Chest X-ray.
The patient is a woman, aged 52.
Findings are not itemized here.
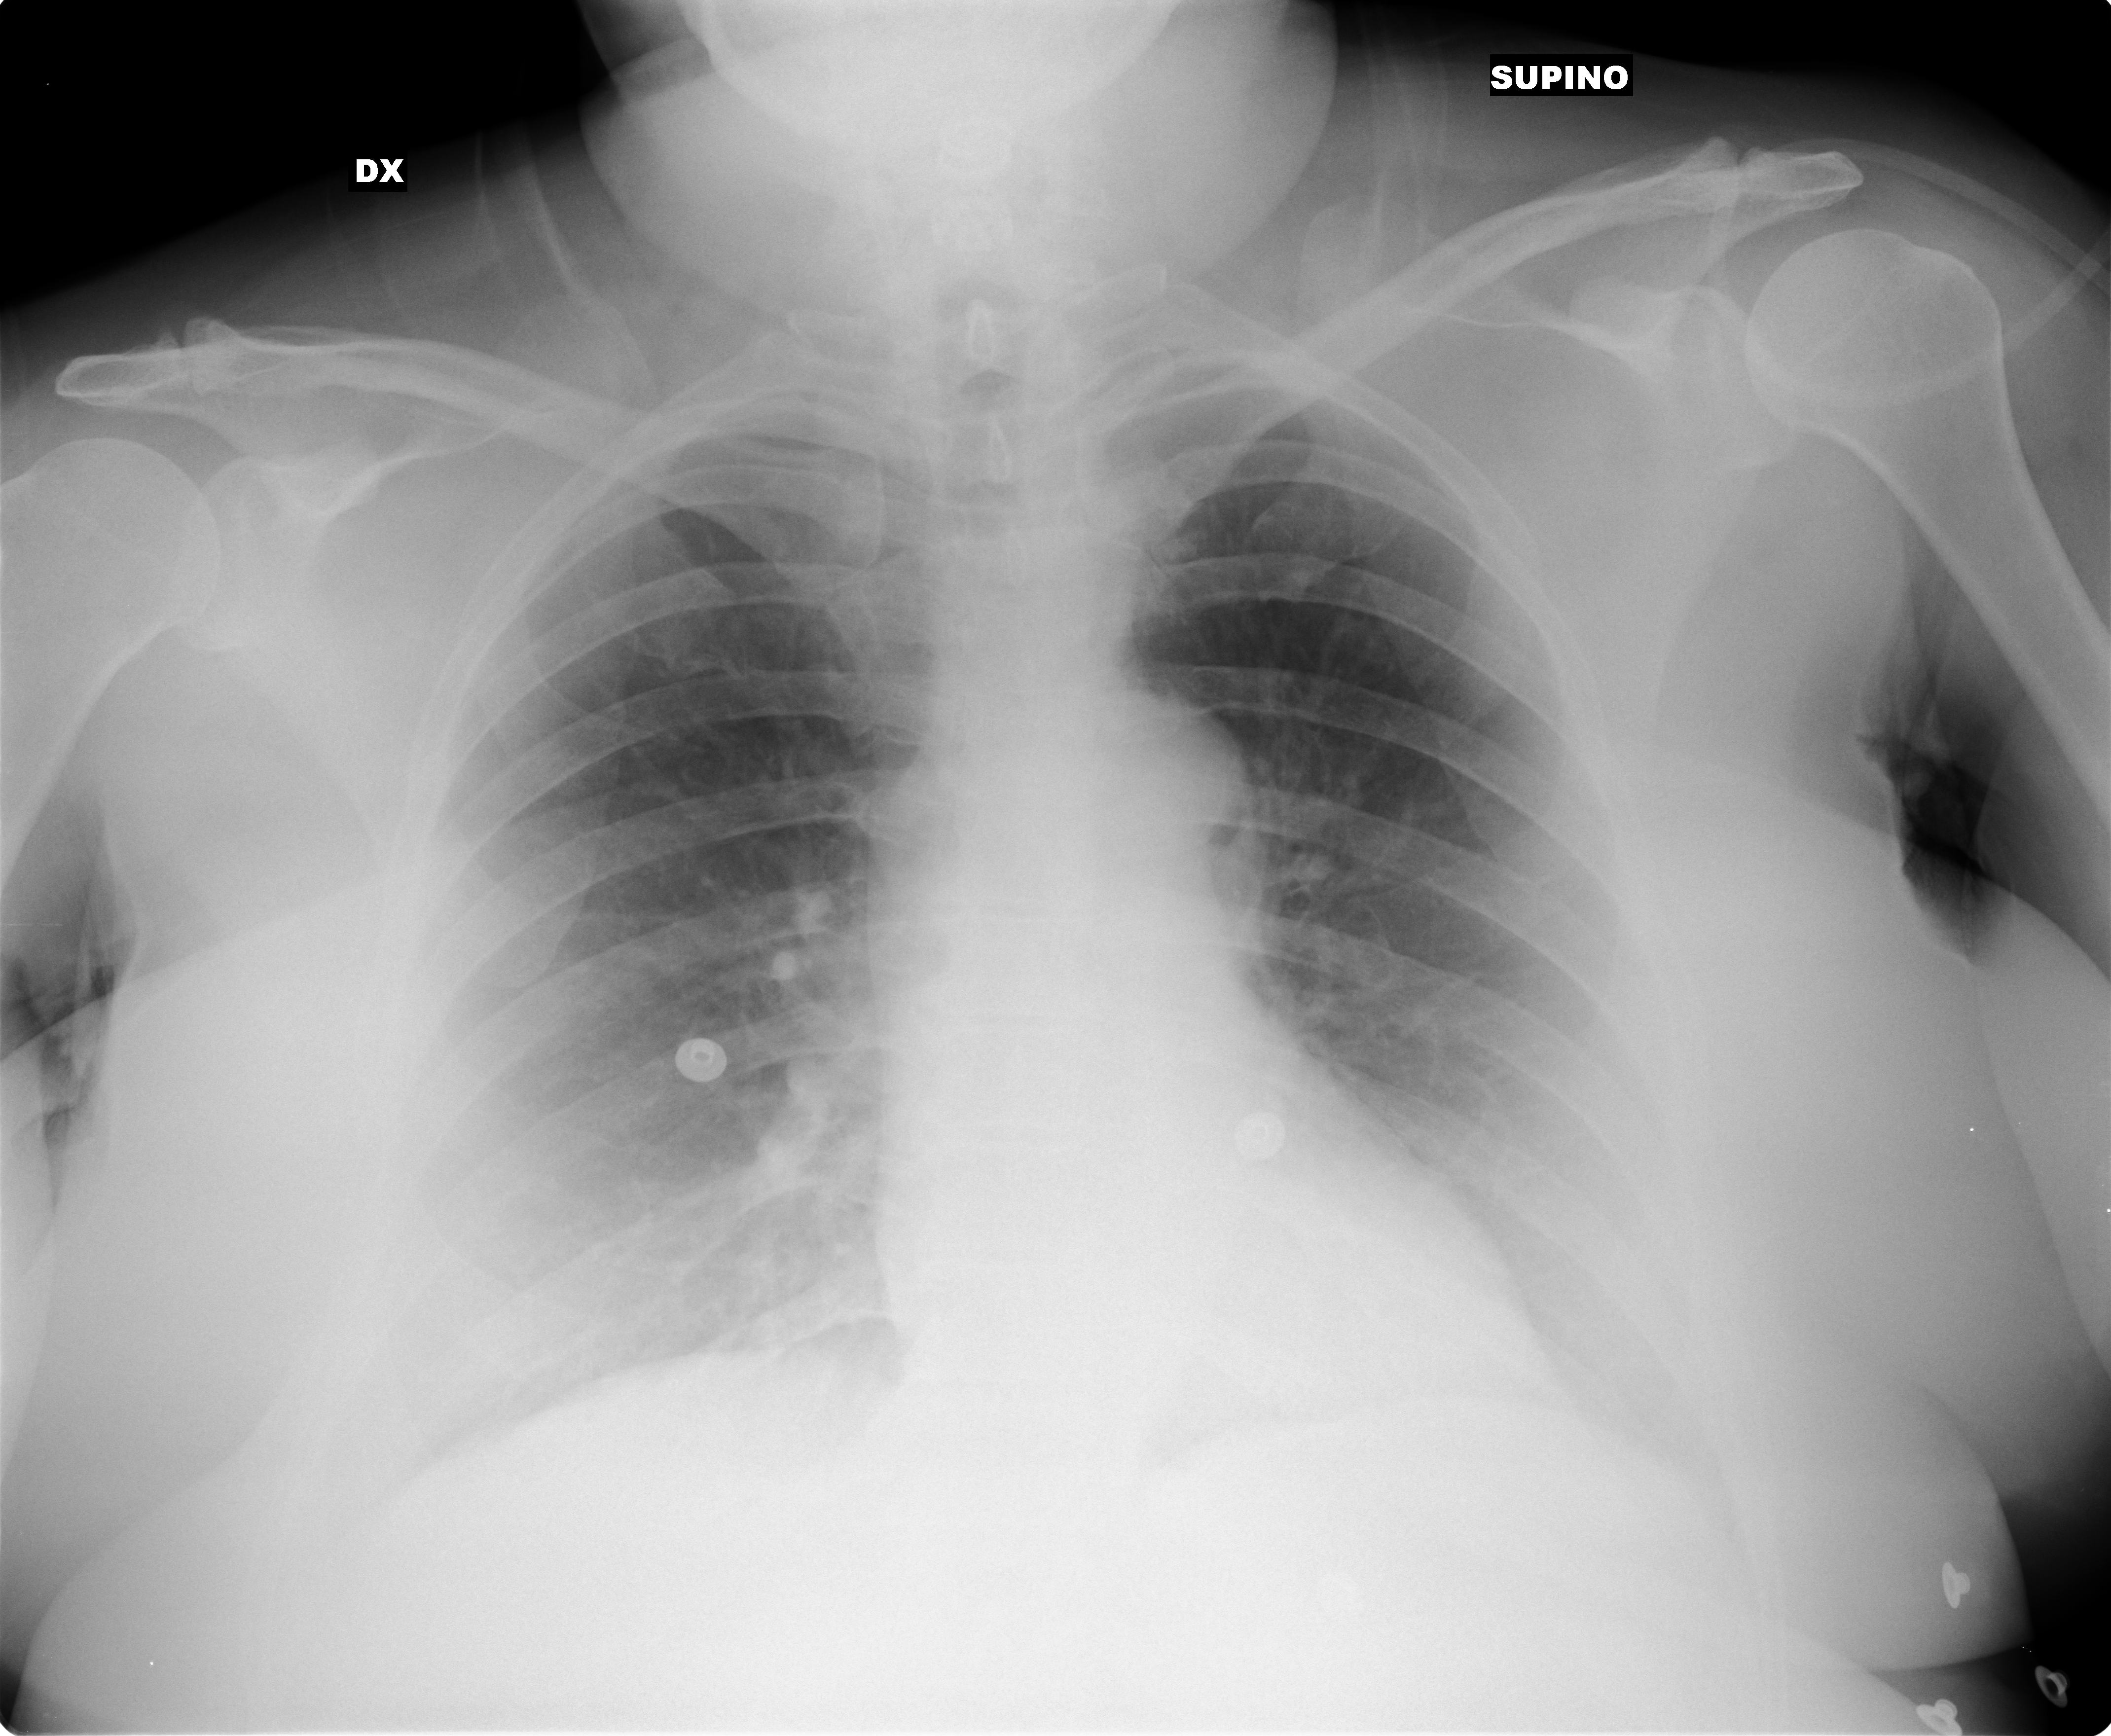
Radiologists classed the examination as showing no apparent lung pathology.
The patient tested negative for COVID-19 on a nasopharyngeal swab.